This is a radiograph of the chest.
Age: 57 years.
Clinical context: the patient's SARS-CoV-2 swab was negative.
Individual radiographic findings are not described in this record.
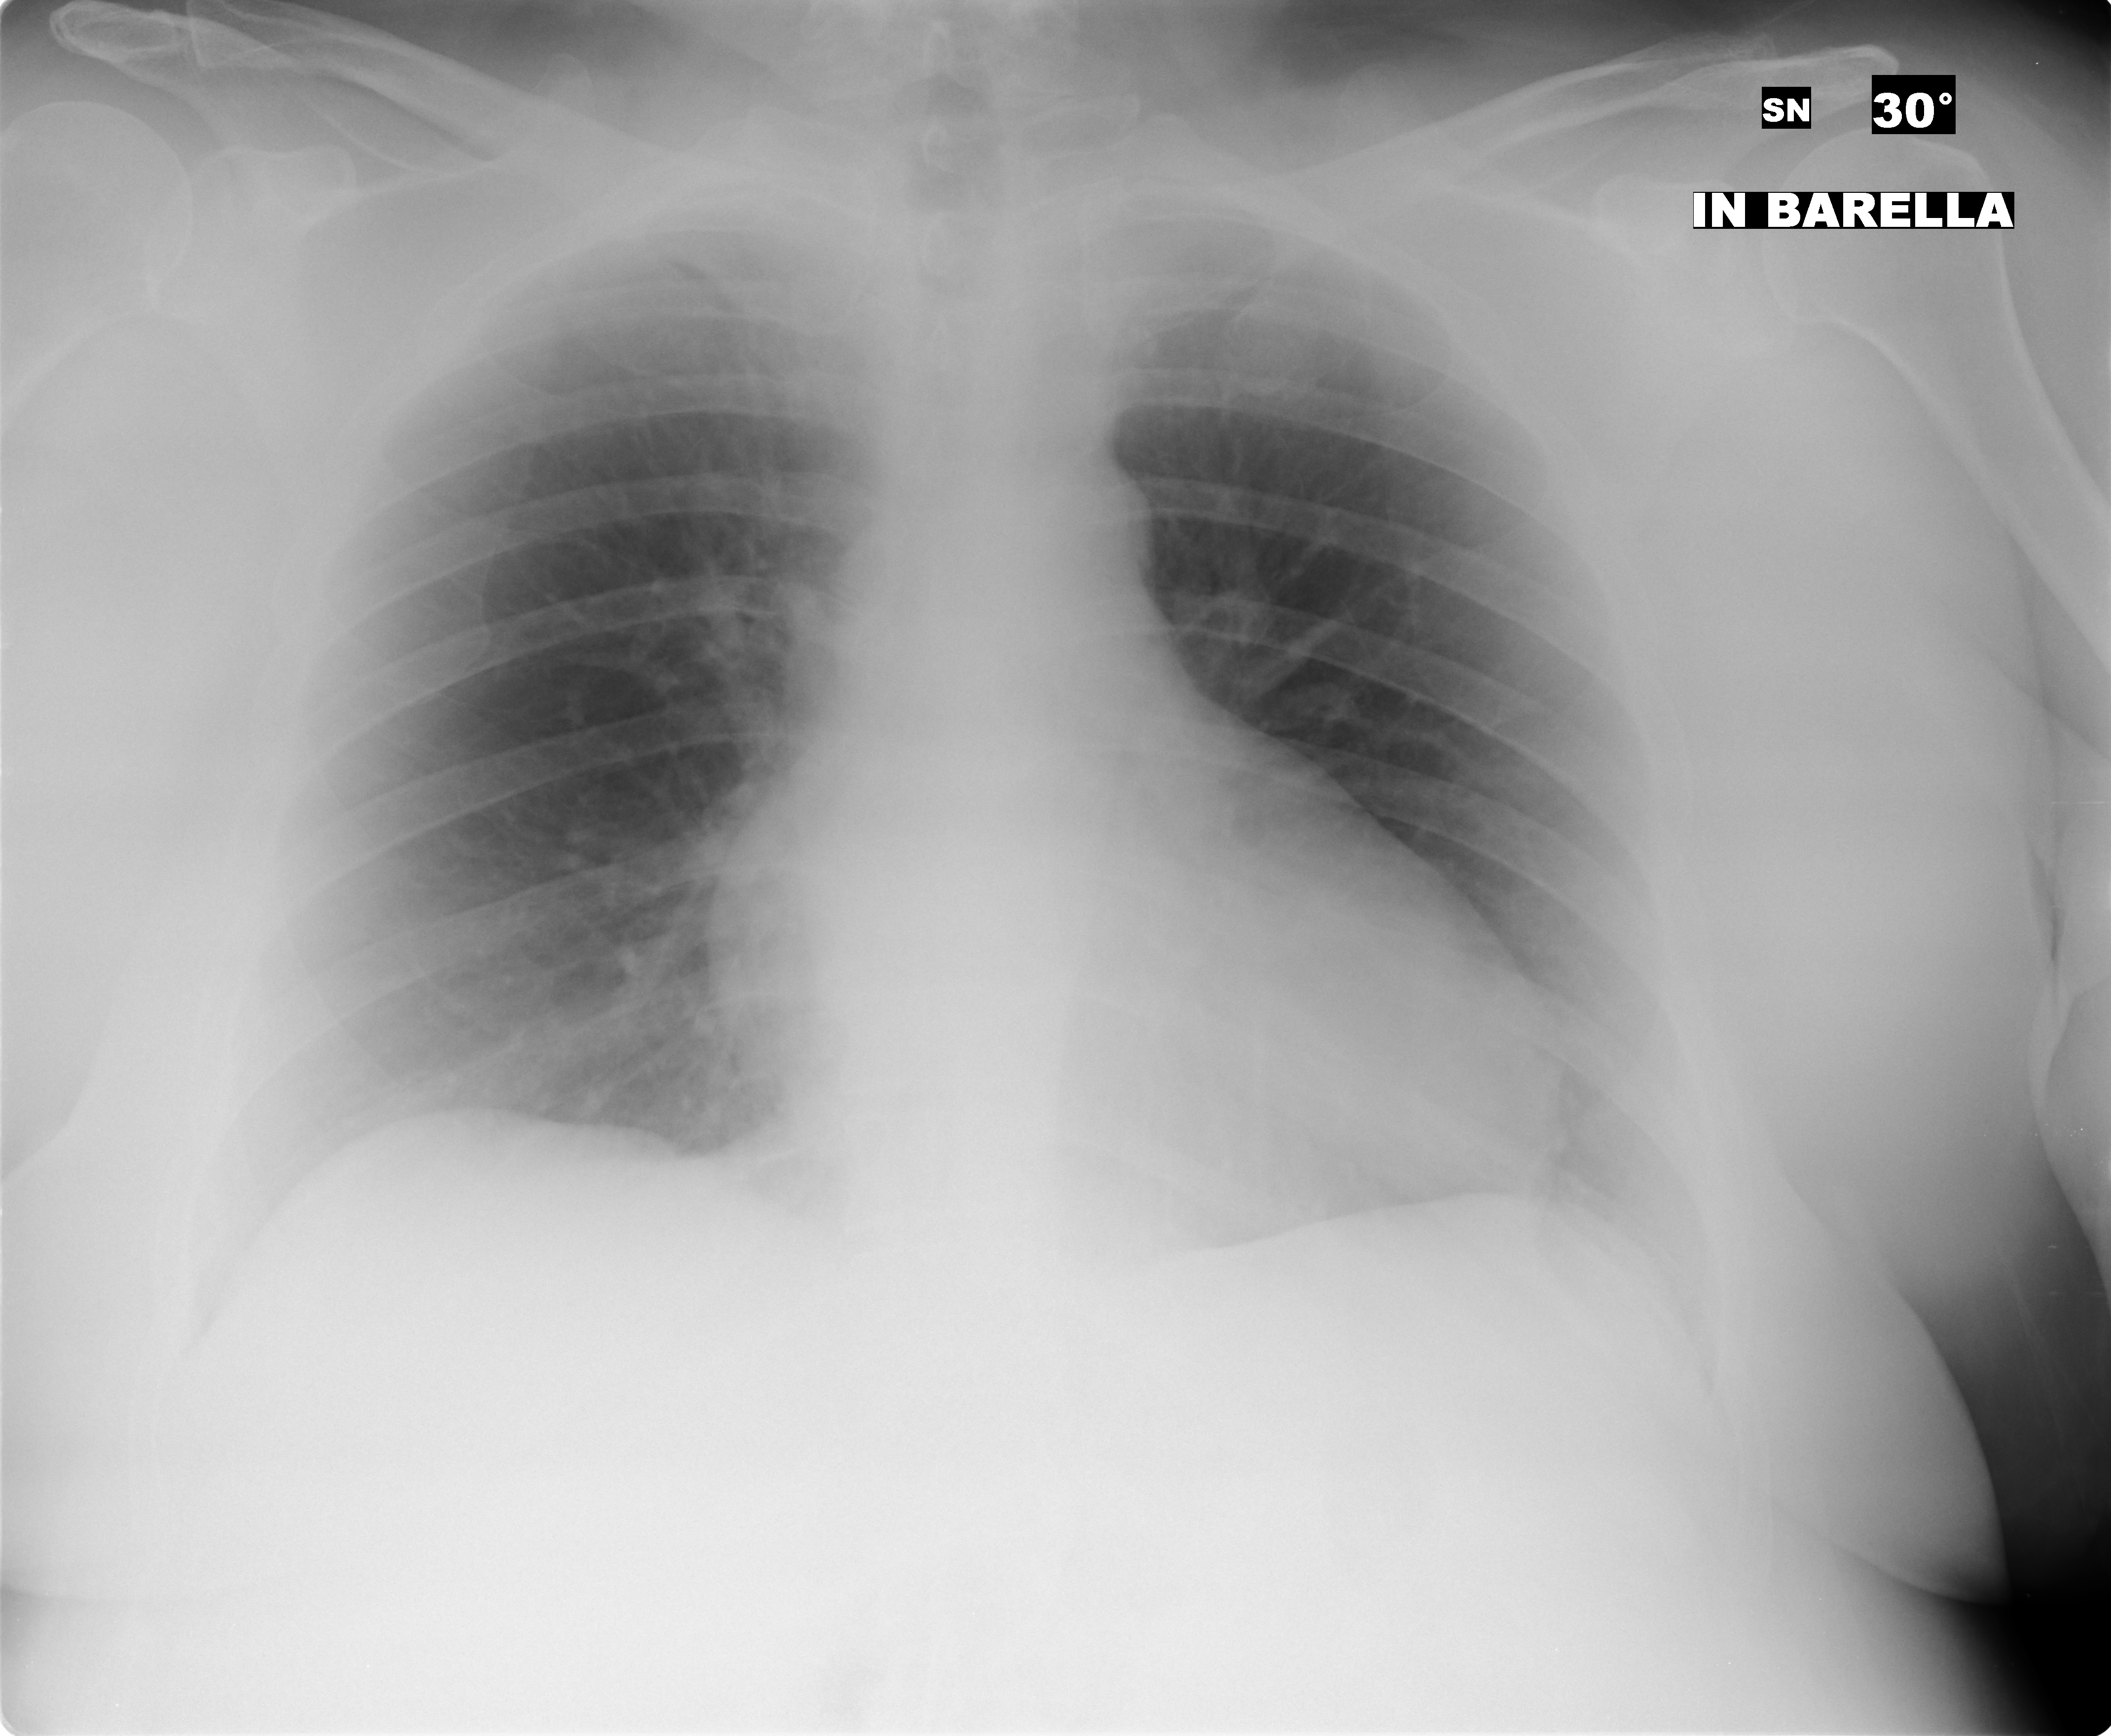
Sex: female
Radiologist review: no apparent lung pathology